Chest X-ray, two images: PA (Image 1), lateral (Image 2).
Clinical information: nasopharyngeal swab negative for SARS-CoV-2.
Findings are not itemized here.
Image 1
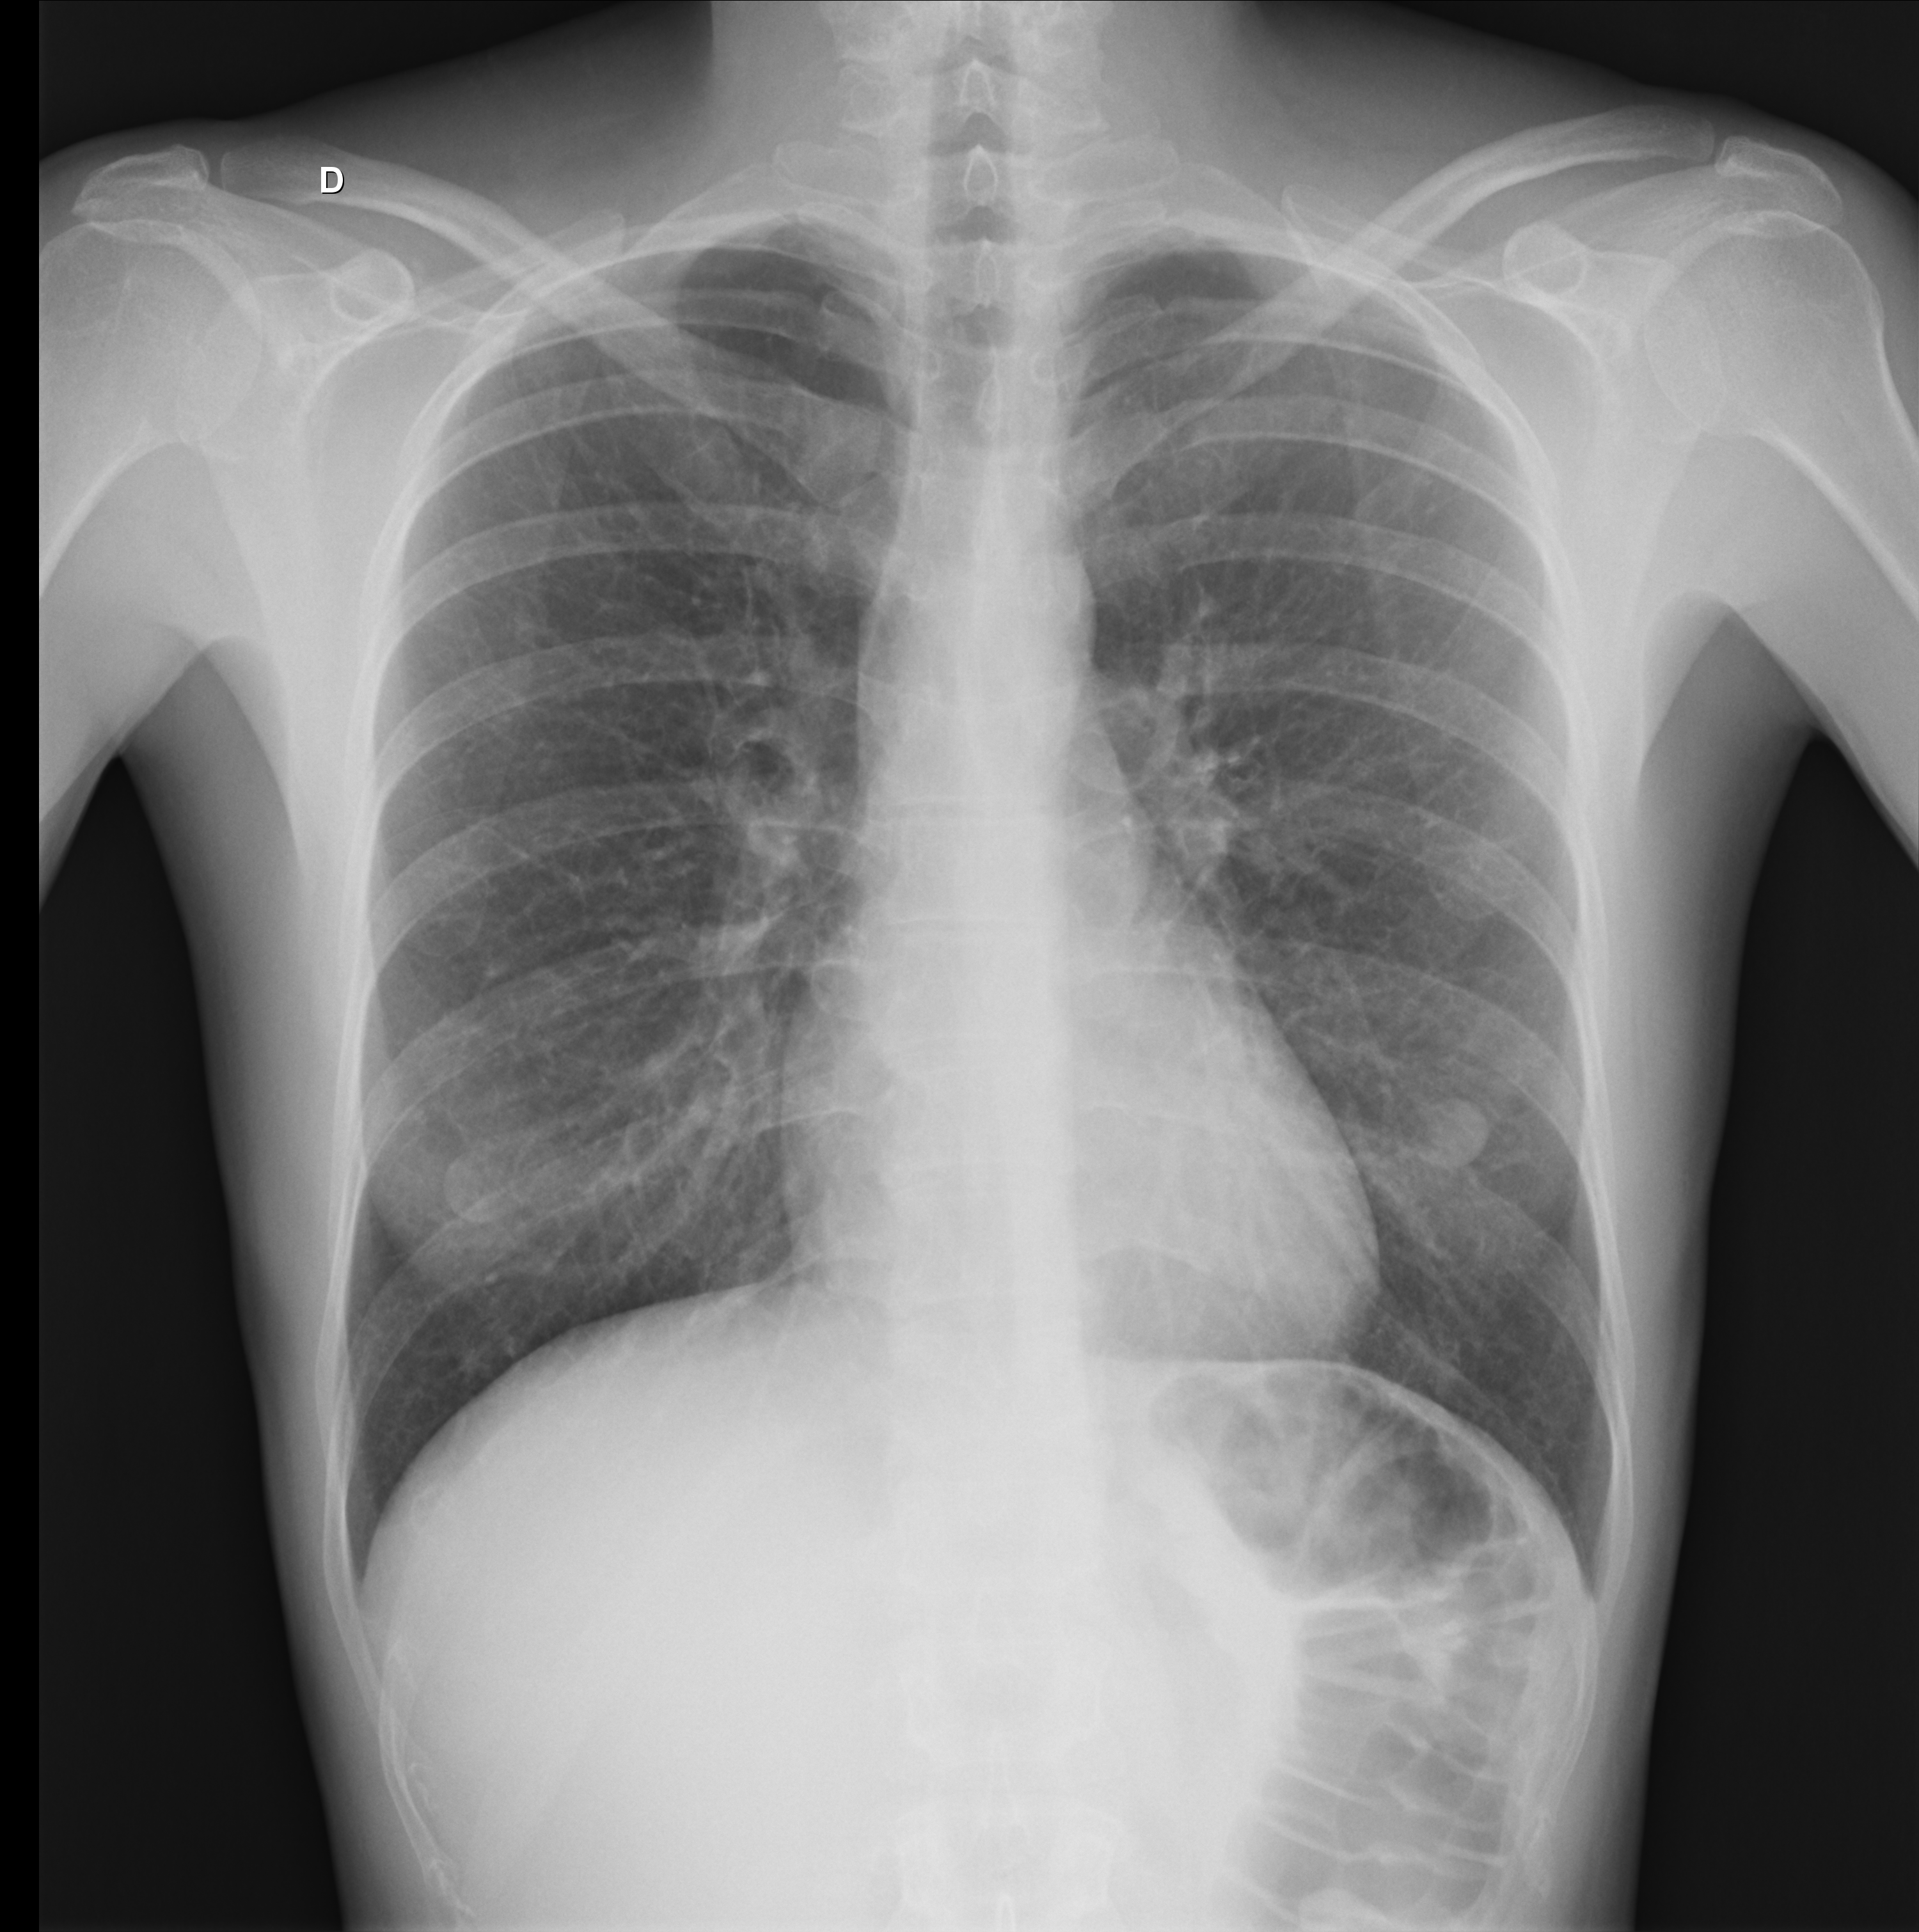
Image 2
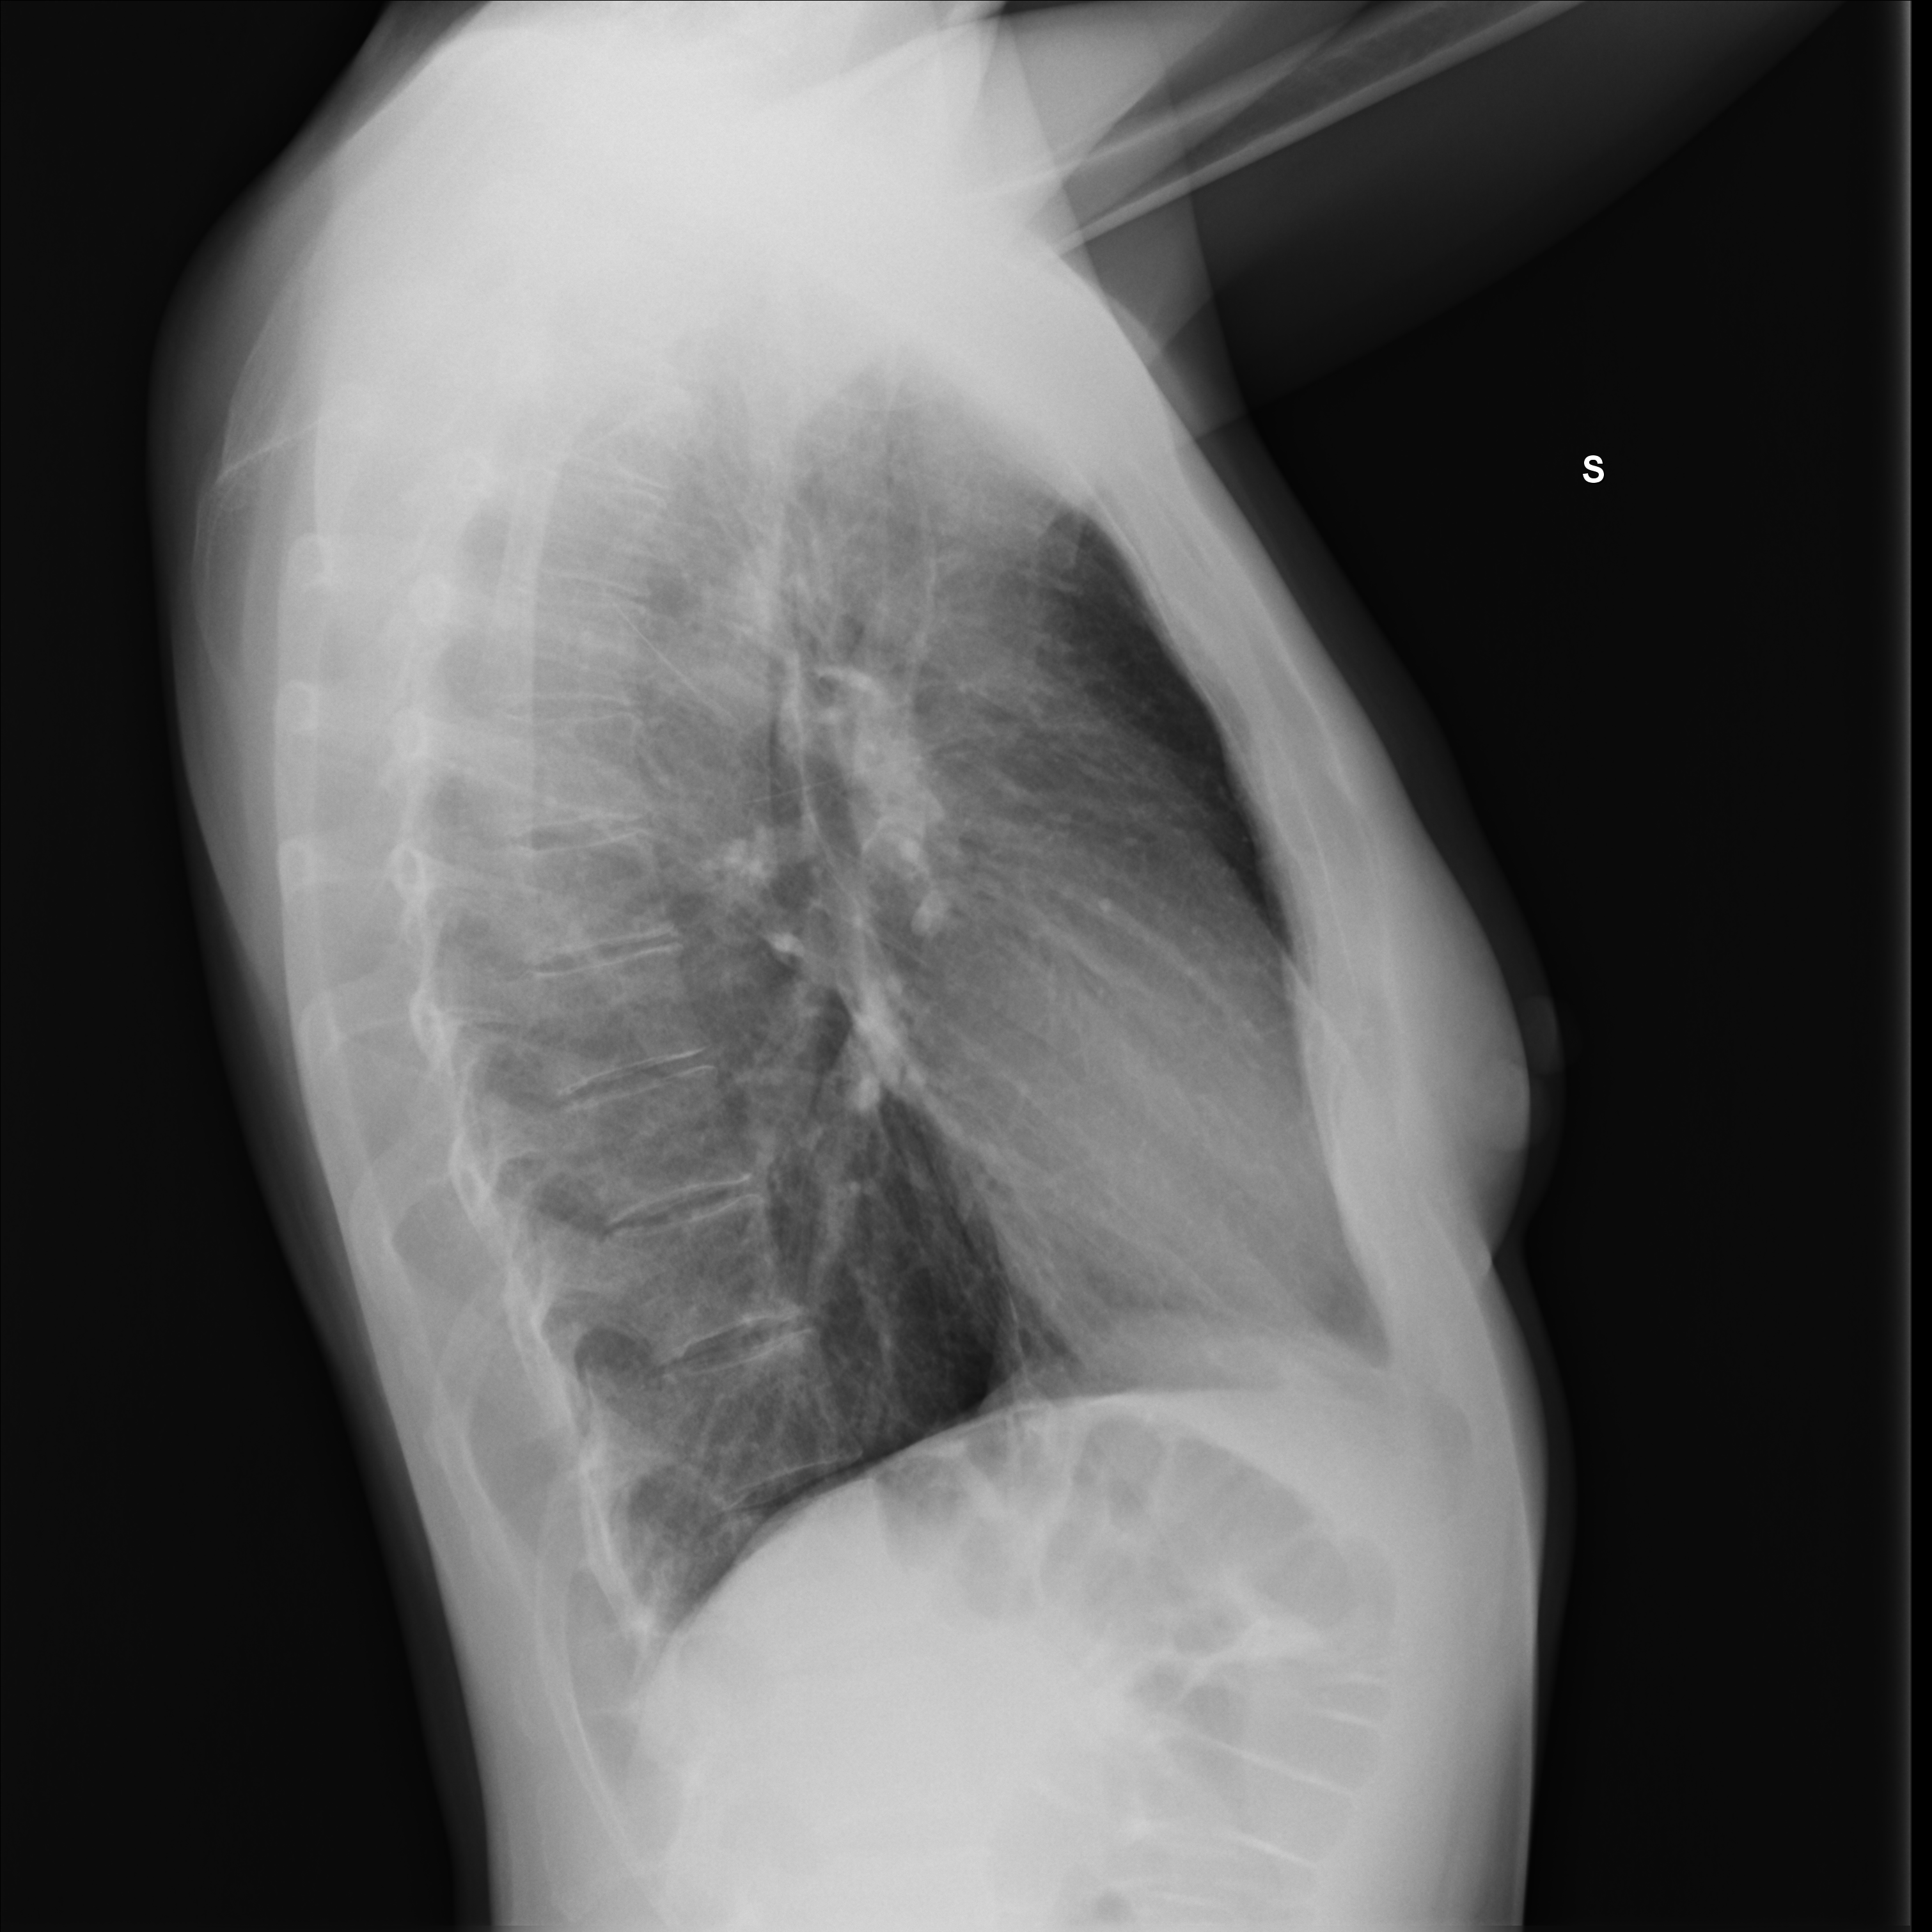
No apparent lung pathology was recorded.